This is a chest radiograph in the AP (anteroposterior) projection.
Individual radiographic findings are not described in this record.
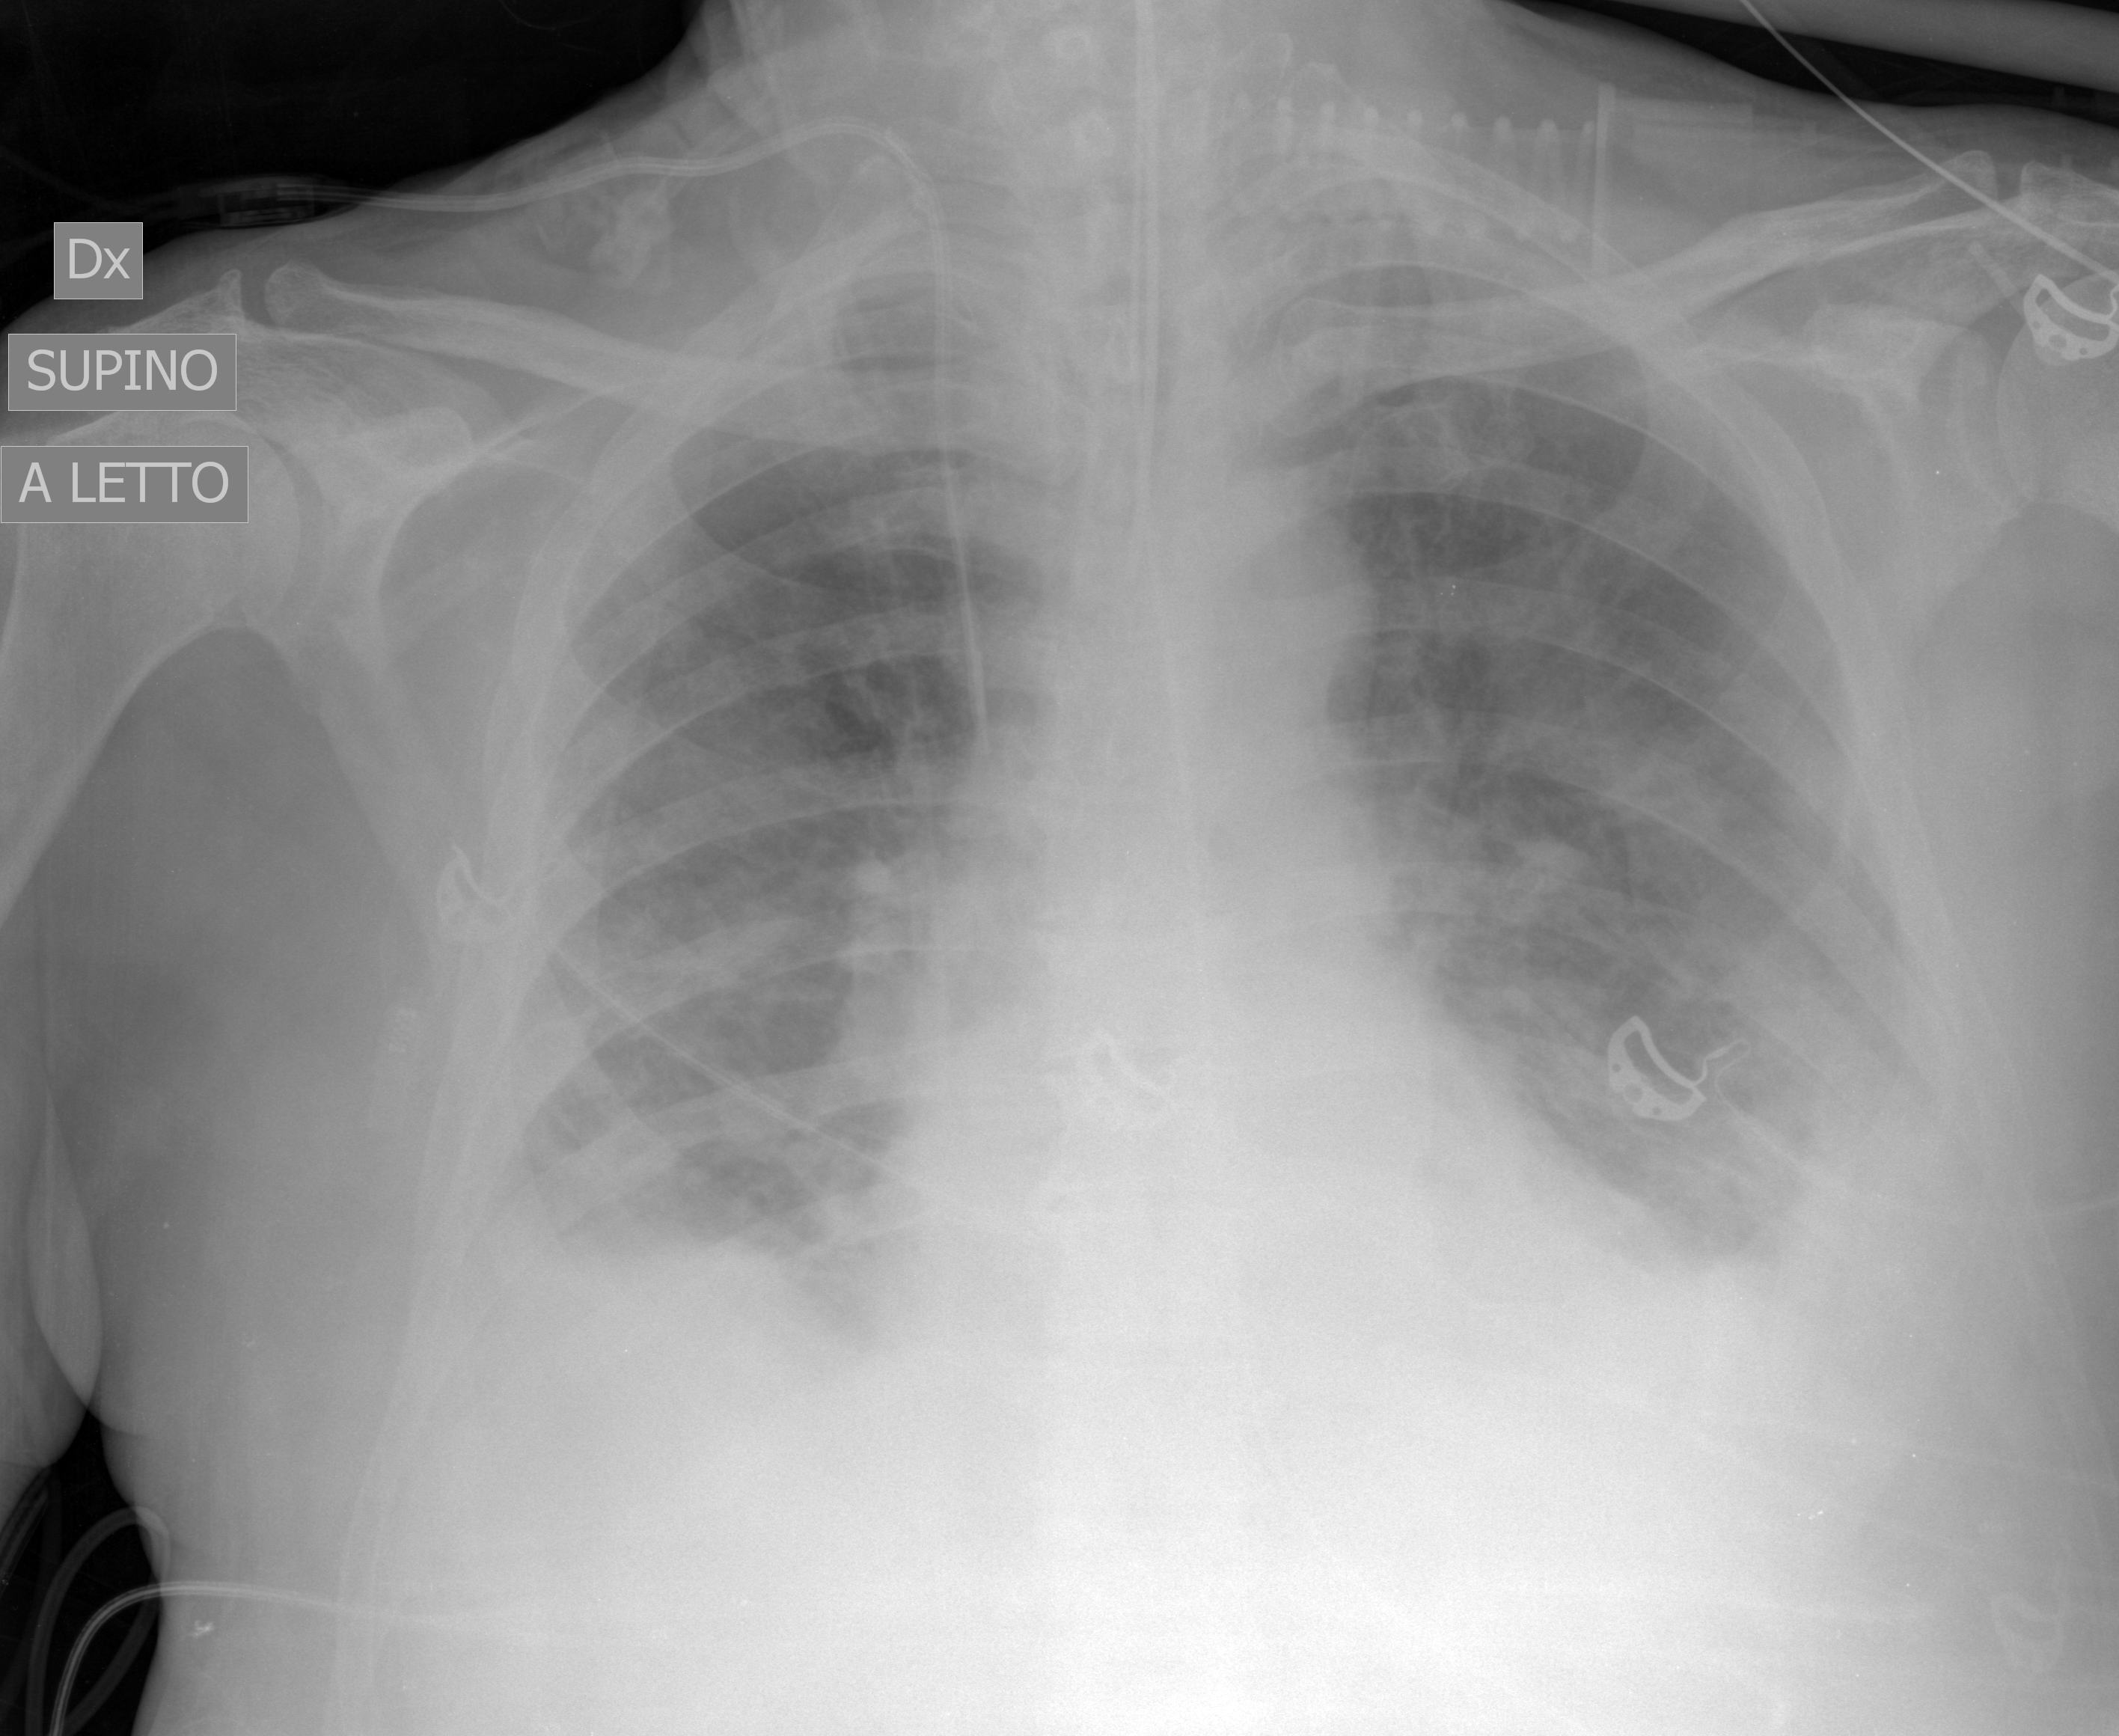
SARS-CoV-2 swab:
Positive.